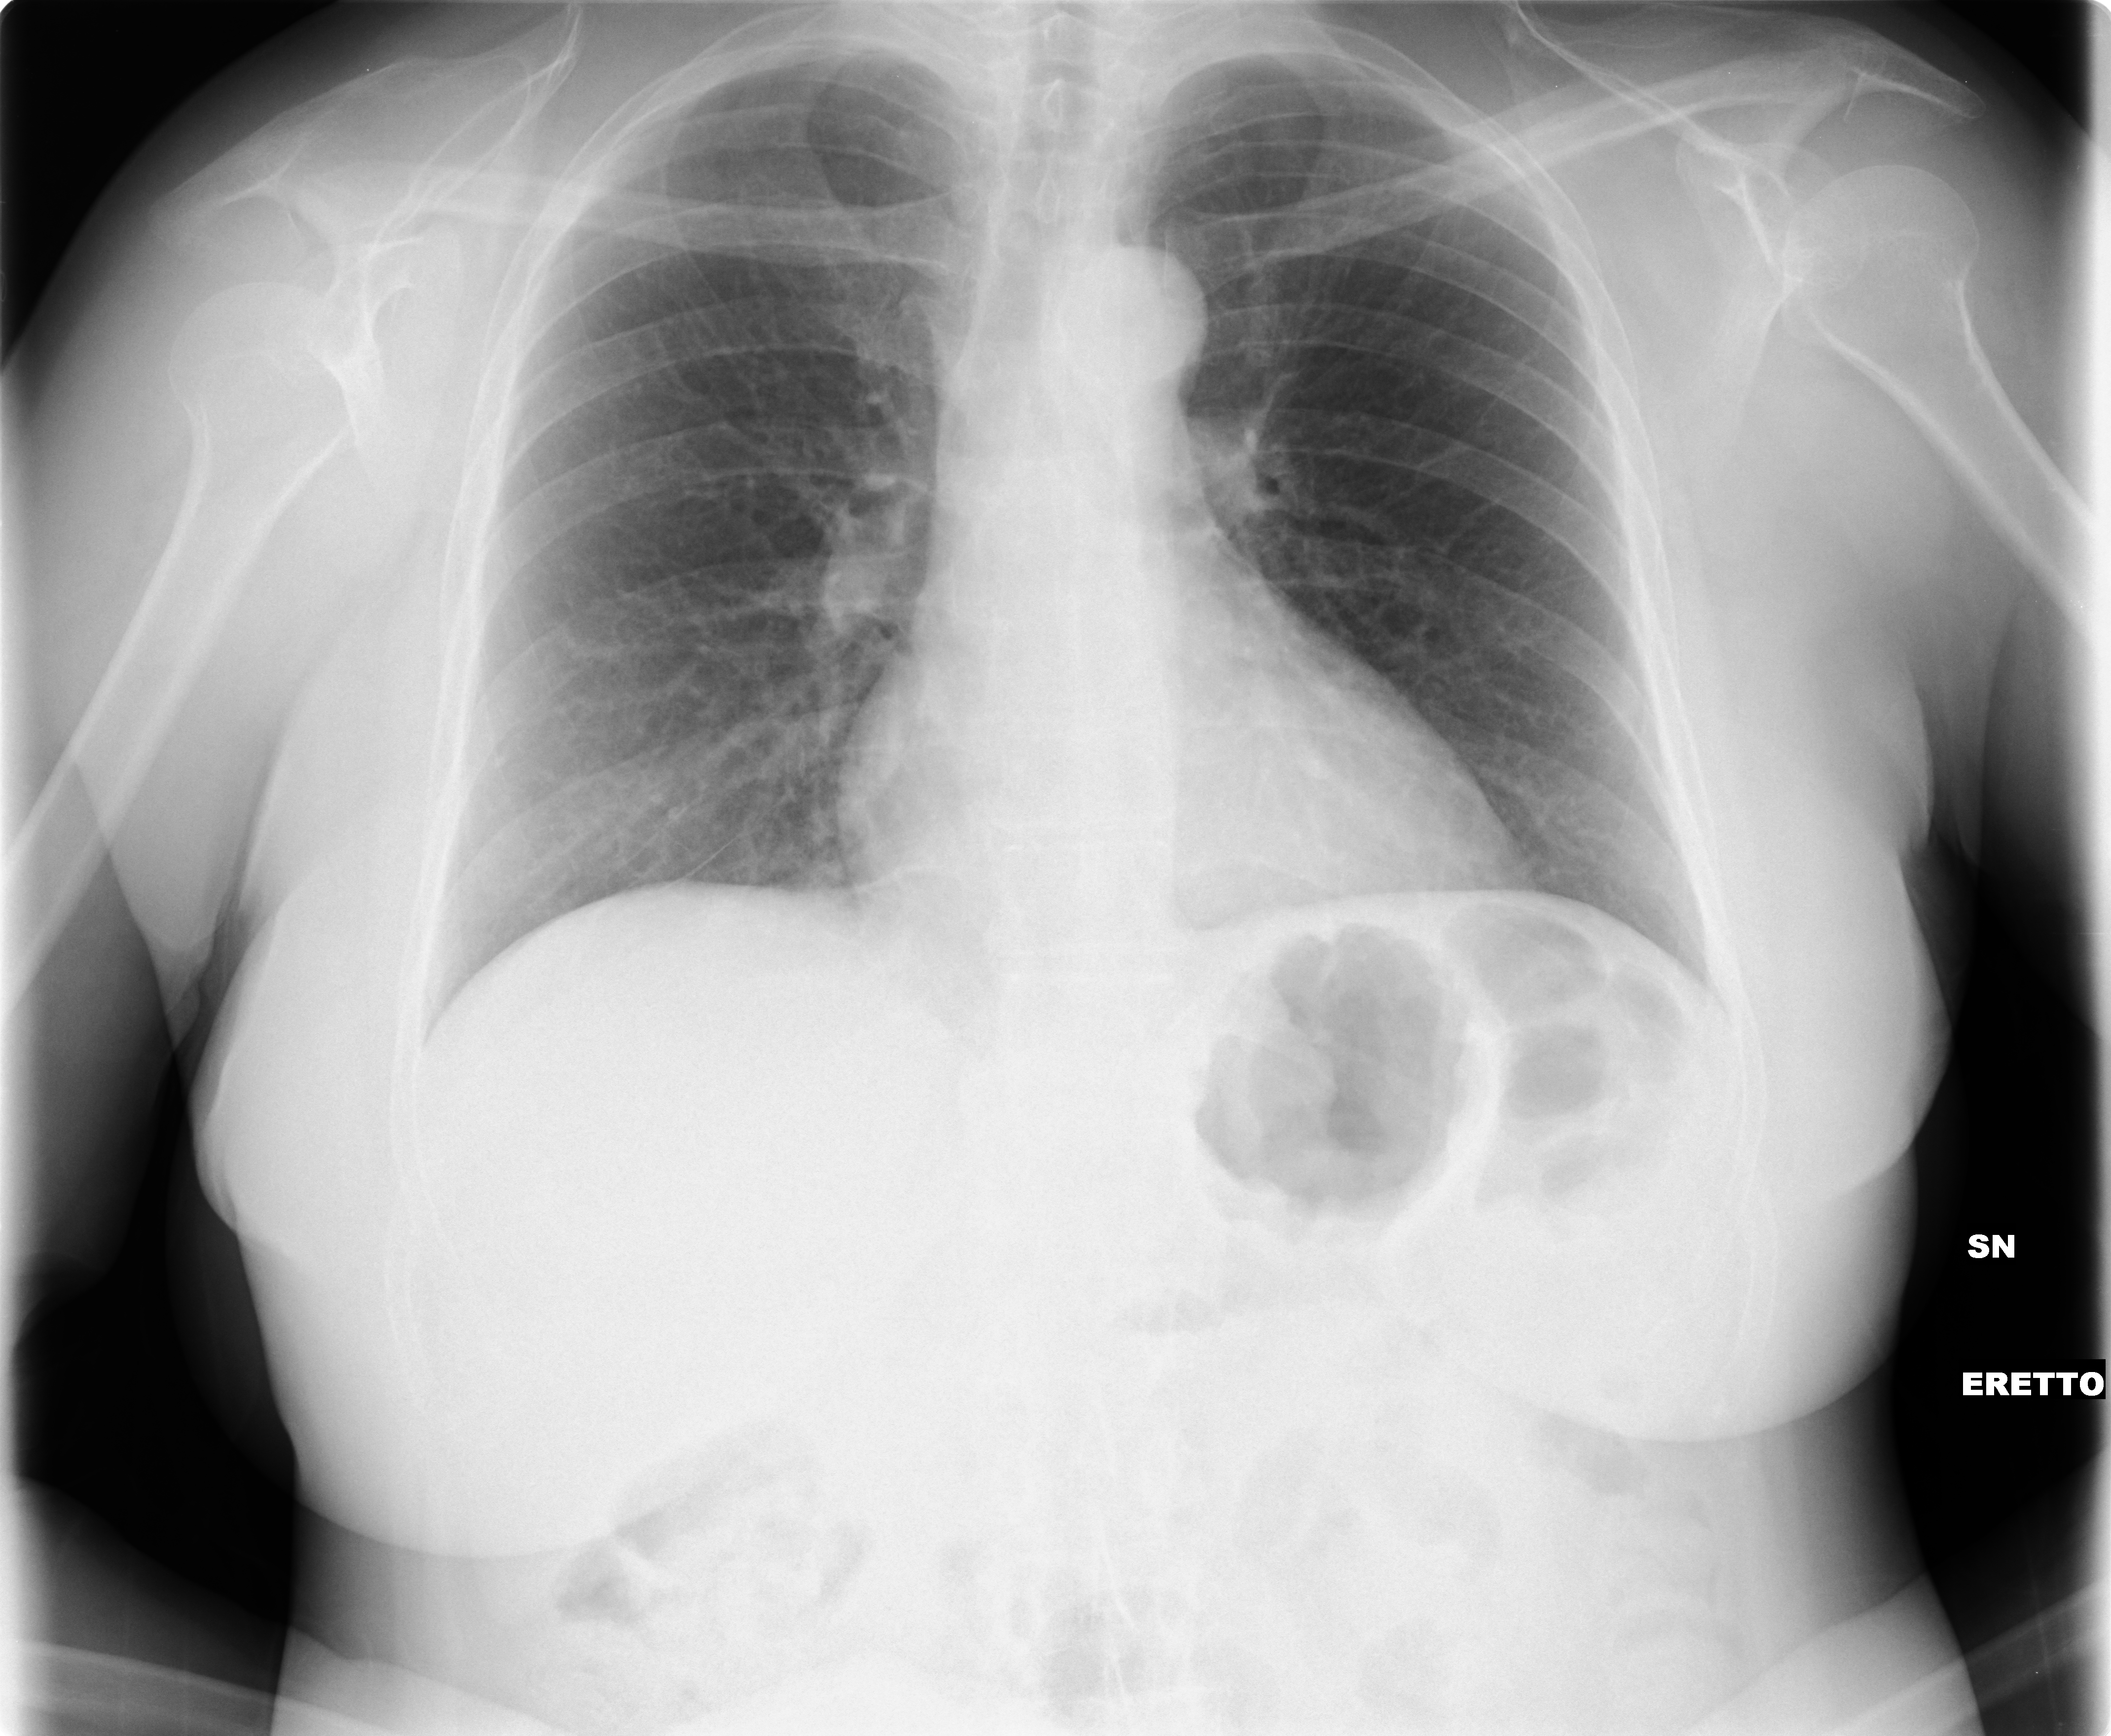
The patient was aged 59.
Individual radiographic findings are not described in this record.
Study: chest radiograph
Patient sex: female
Radiologists' label: no apparent lung abnormality
SARS-CoV-2 swab result: positive (virus detected)